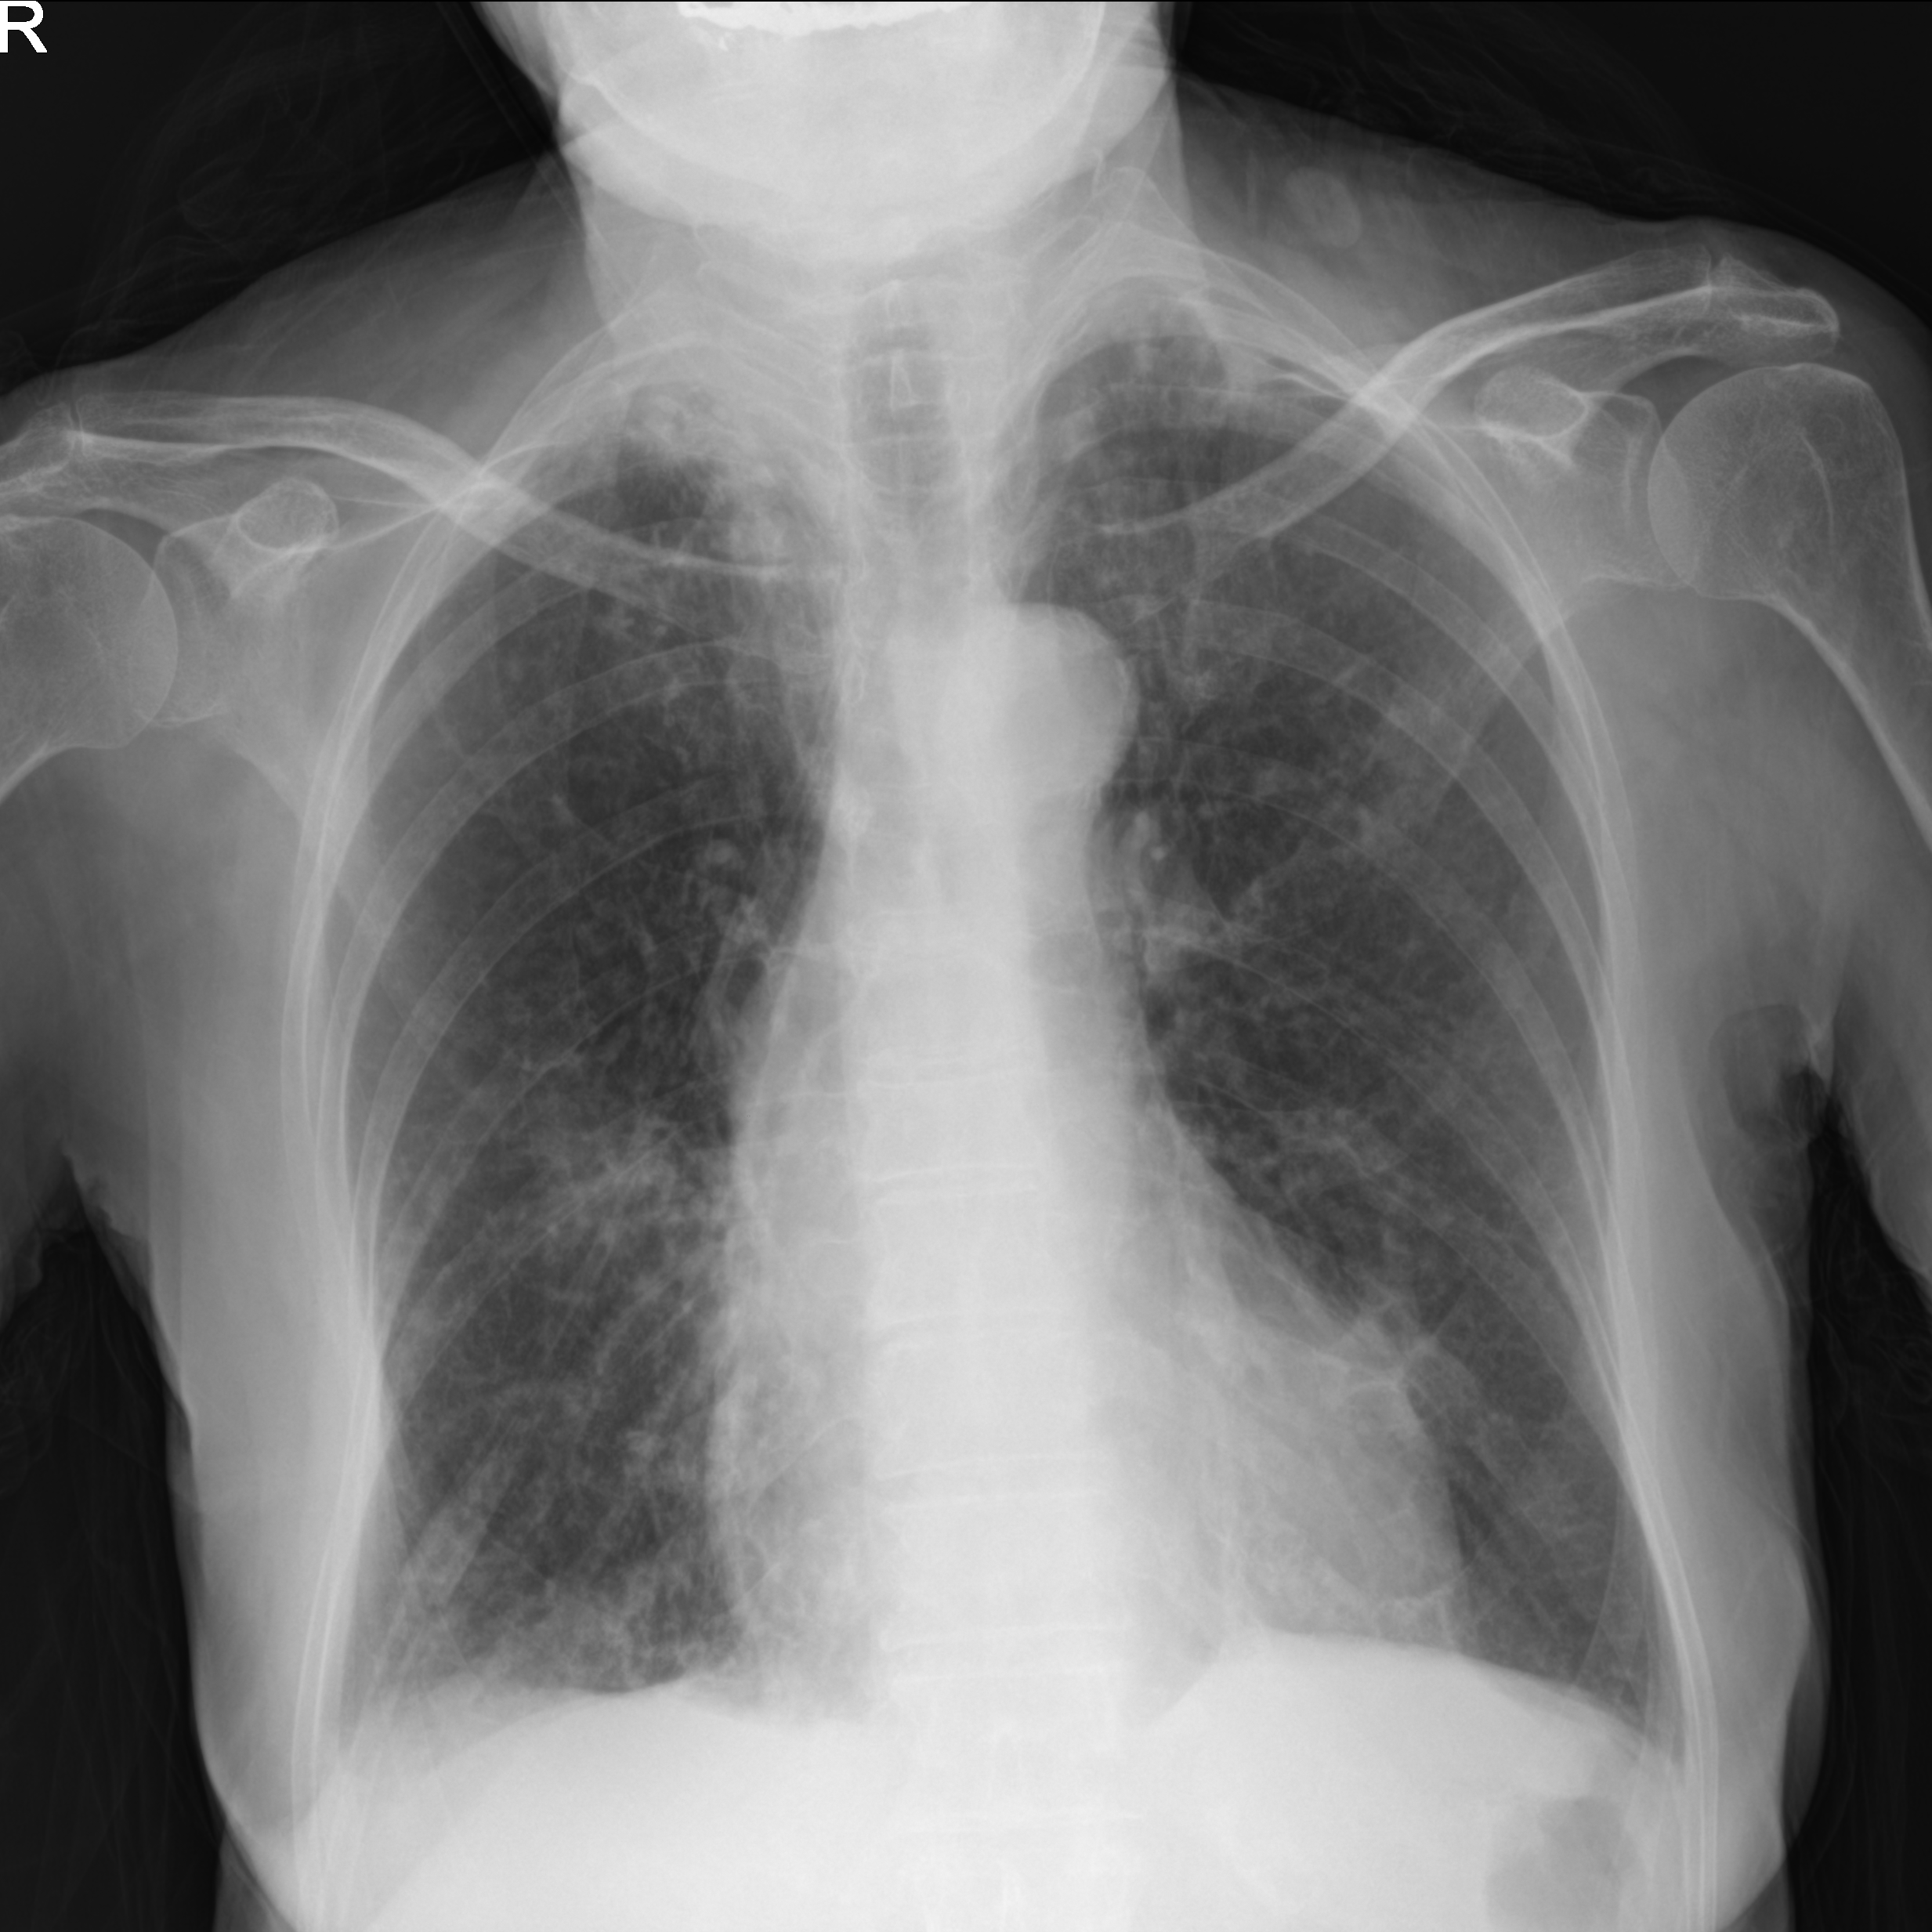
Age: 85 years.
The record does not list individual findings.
Examination: CXR
Projection: AP
Sex: female
COVID-19 swab: positive (virus detected)